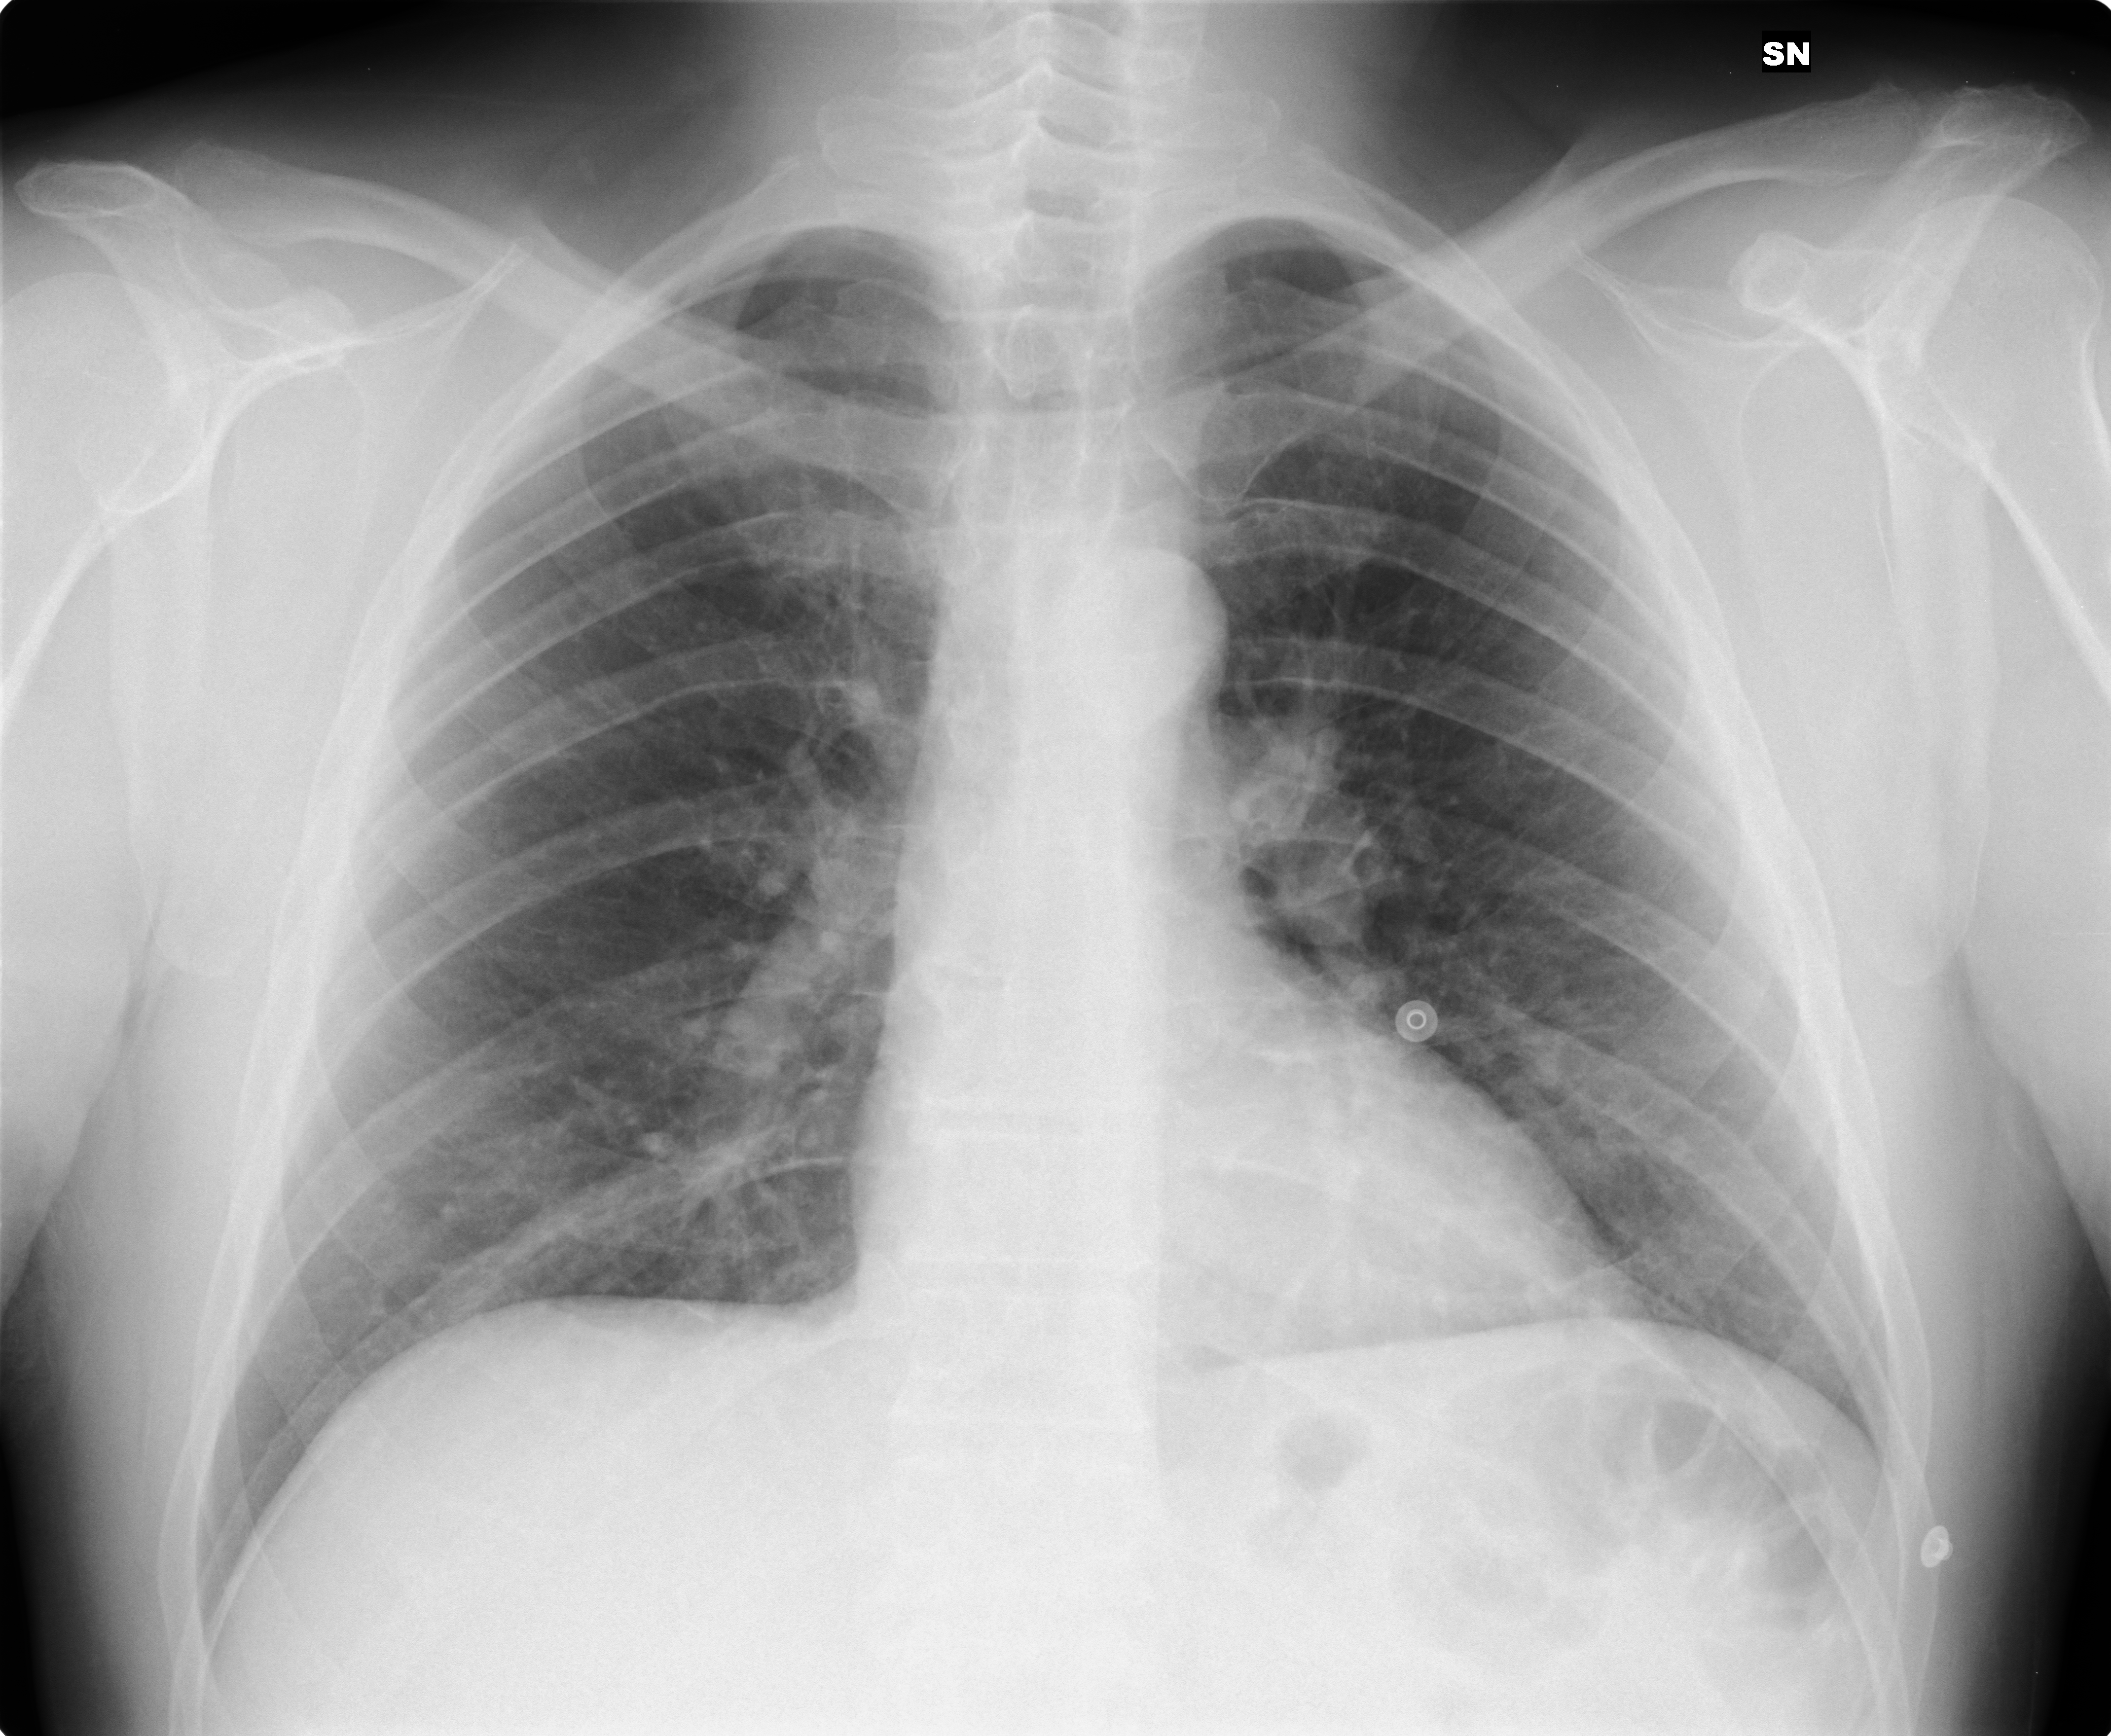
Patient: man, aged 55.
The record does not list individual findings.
Examination: chest radiograph.
The patient tested positive for COVID-19 on a nasopharyngeal swab.
Review by radiologists found no apparent lung pathology.